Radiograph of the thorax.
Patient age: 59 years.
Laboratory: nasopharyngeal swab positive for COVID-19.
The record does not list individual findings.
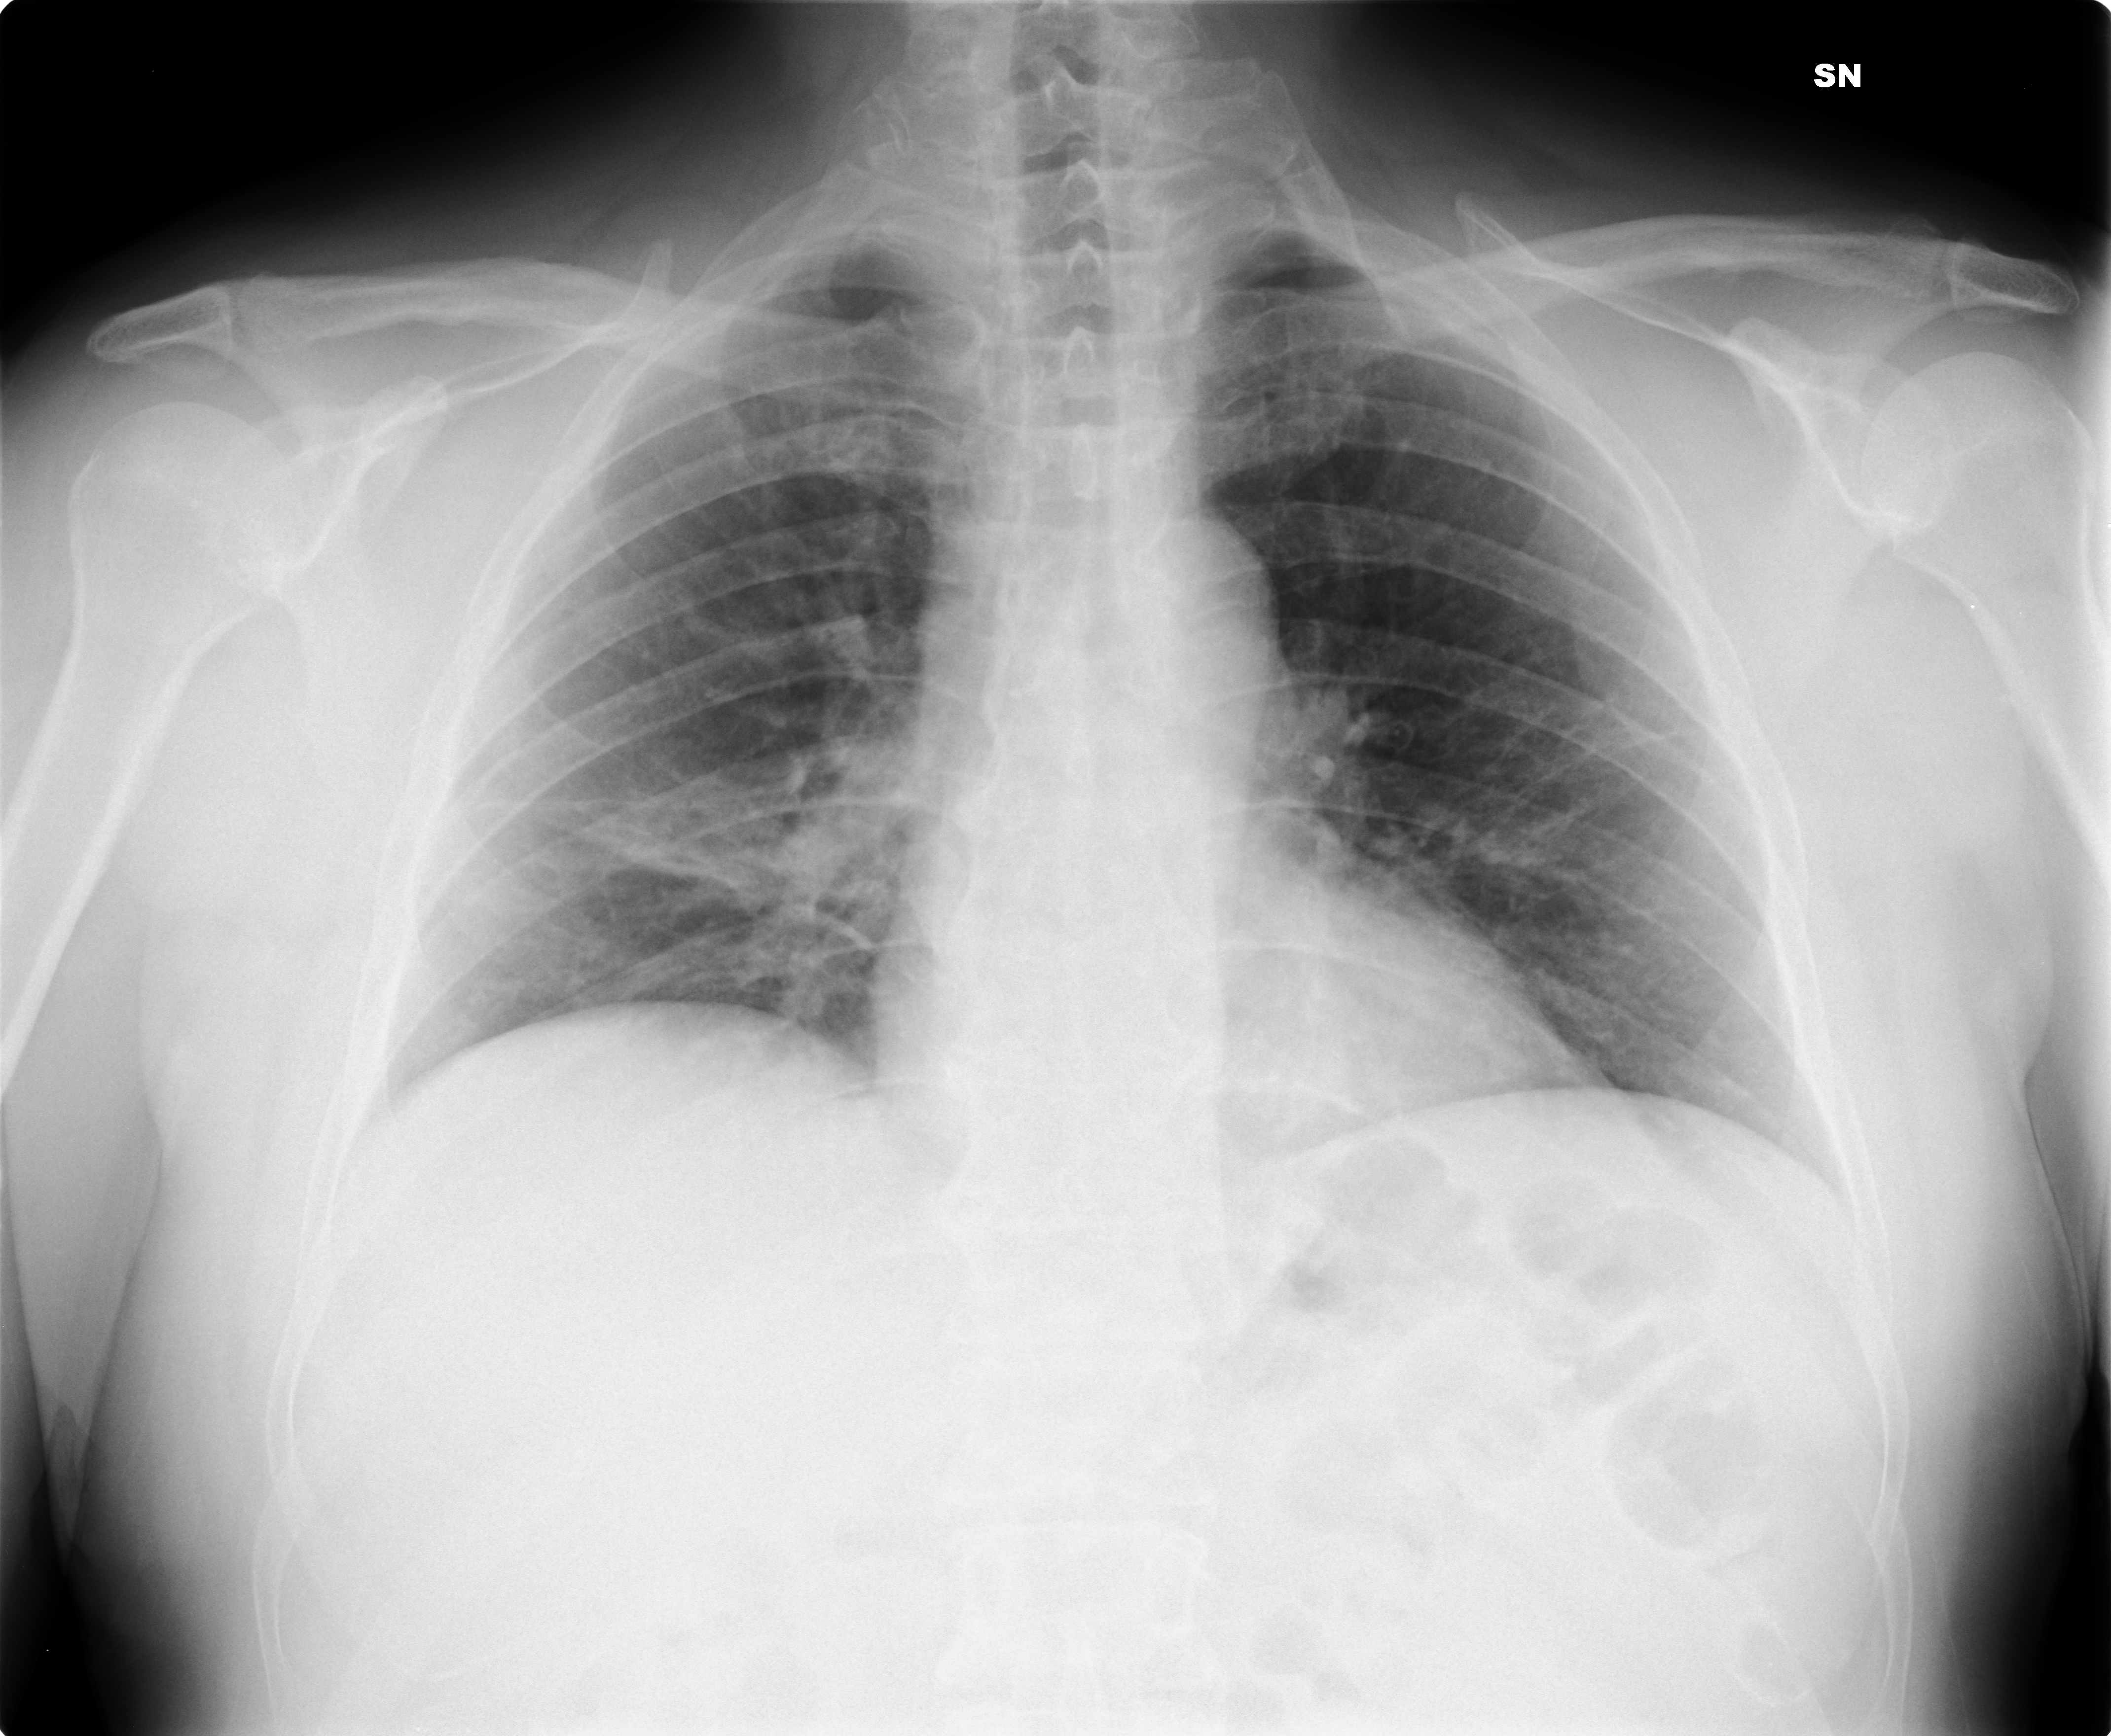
{"patient_sex": "male", "radiologist_label": "abnormal (finding recorded)"}